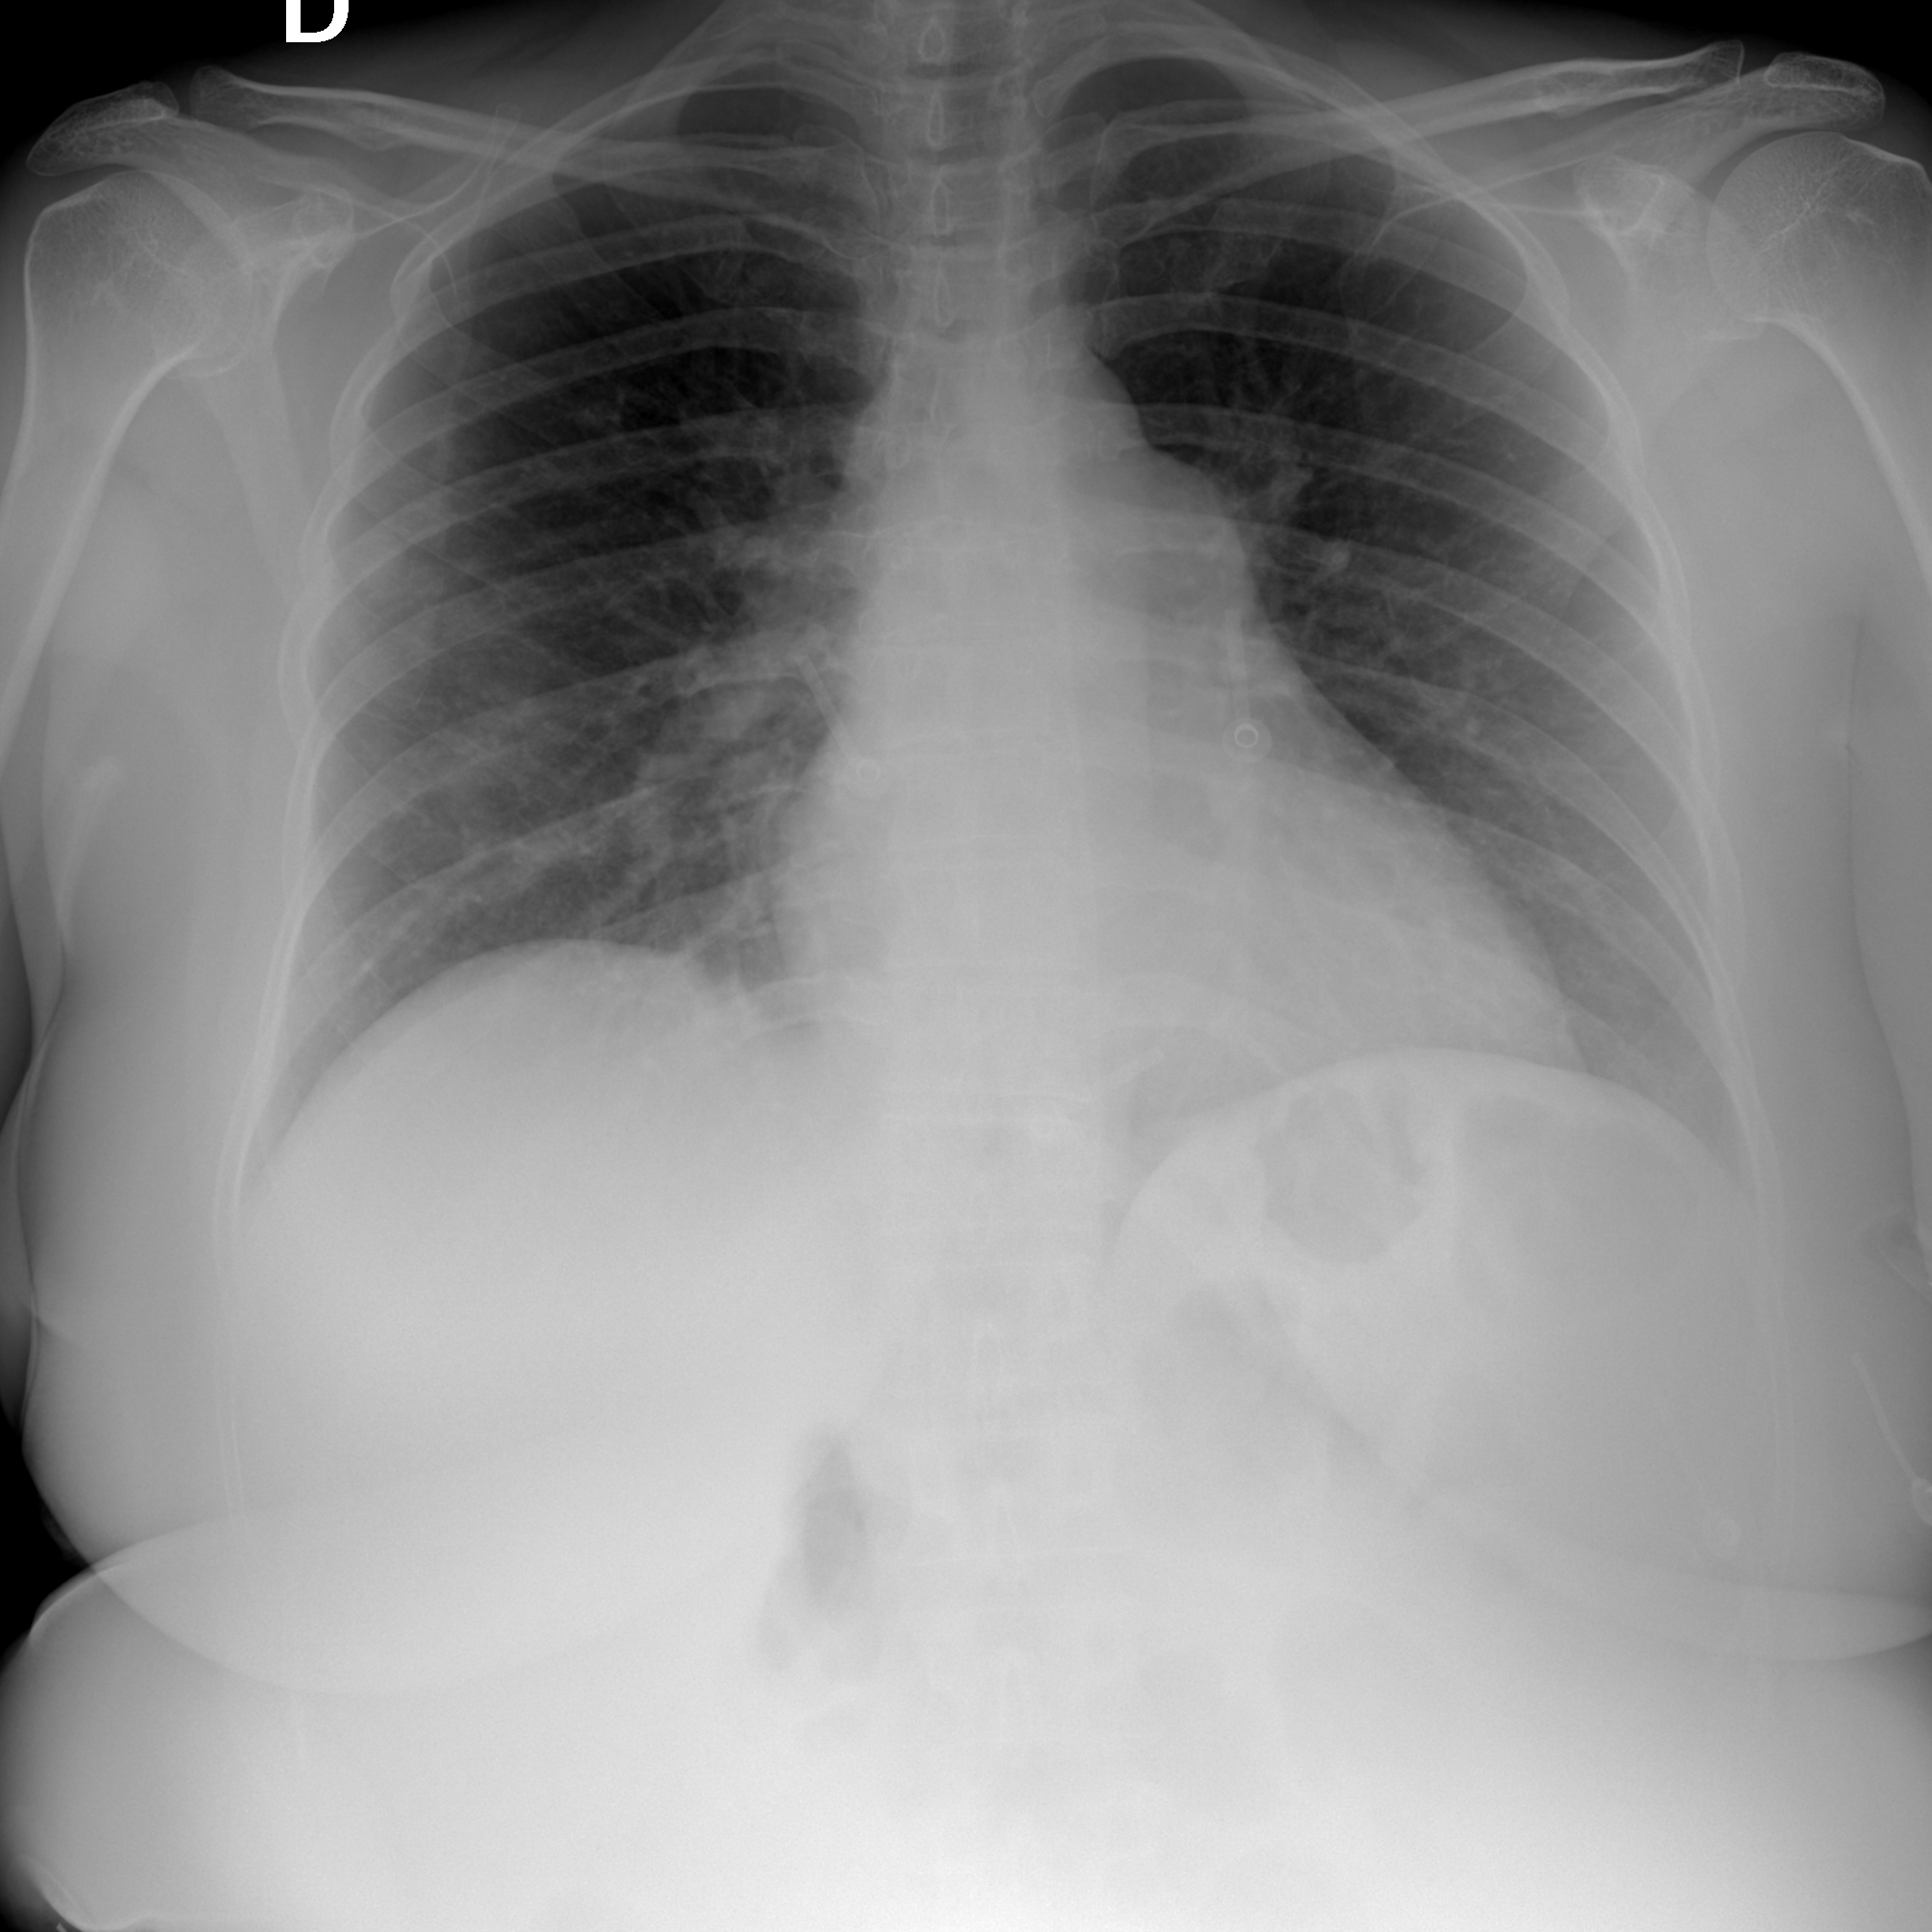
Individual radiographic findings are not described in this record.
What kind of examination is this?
This is a radiograph of the chest.
A nasopharyngeal swab confirmed SARS-CoV-2 infection in this patient.